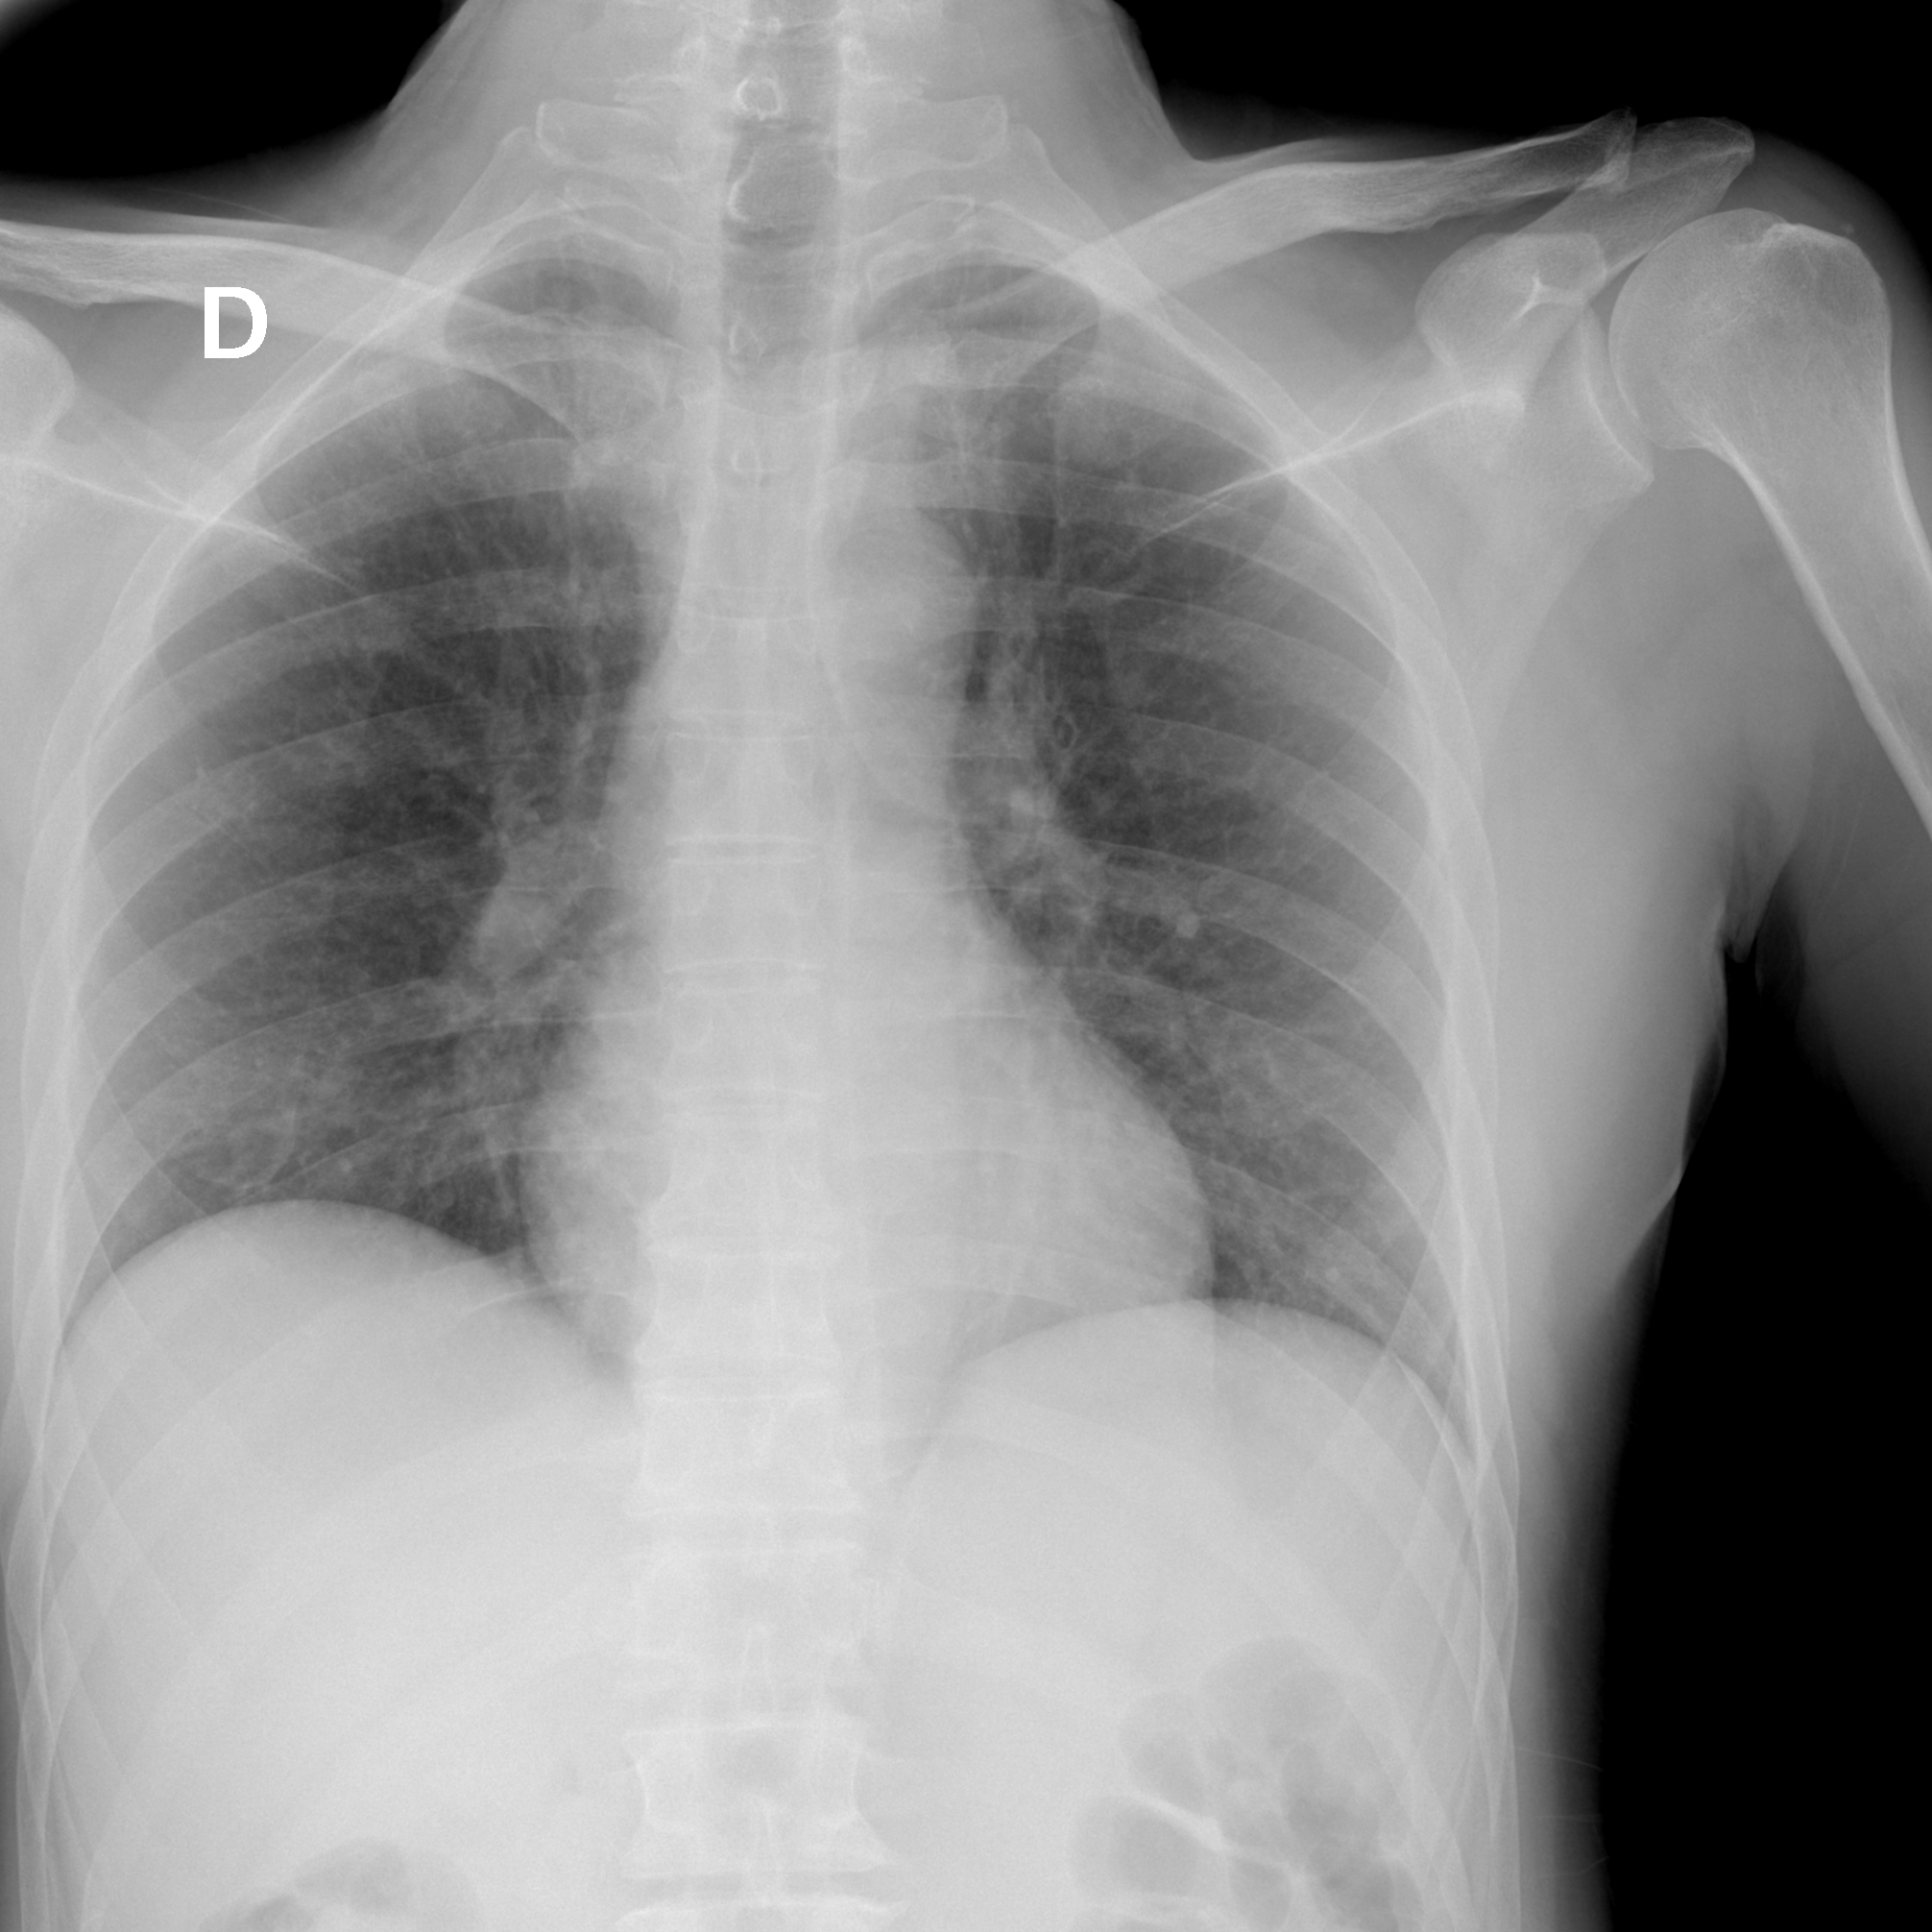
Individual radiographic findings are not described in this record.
CXR, anteroposterior (AP).
SARS-CoV-2 swab:
Positive.